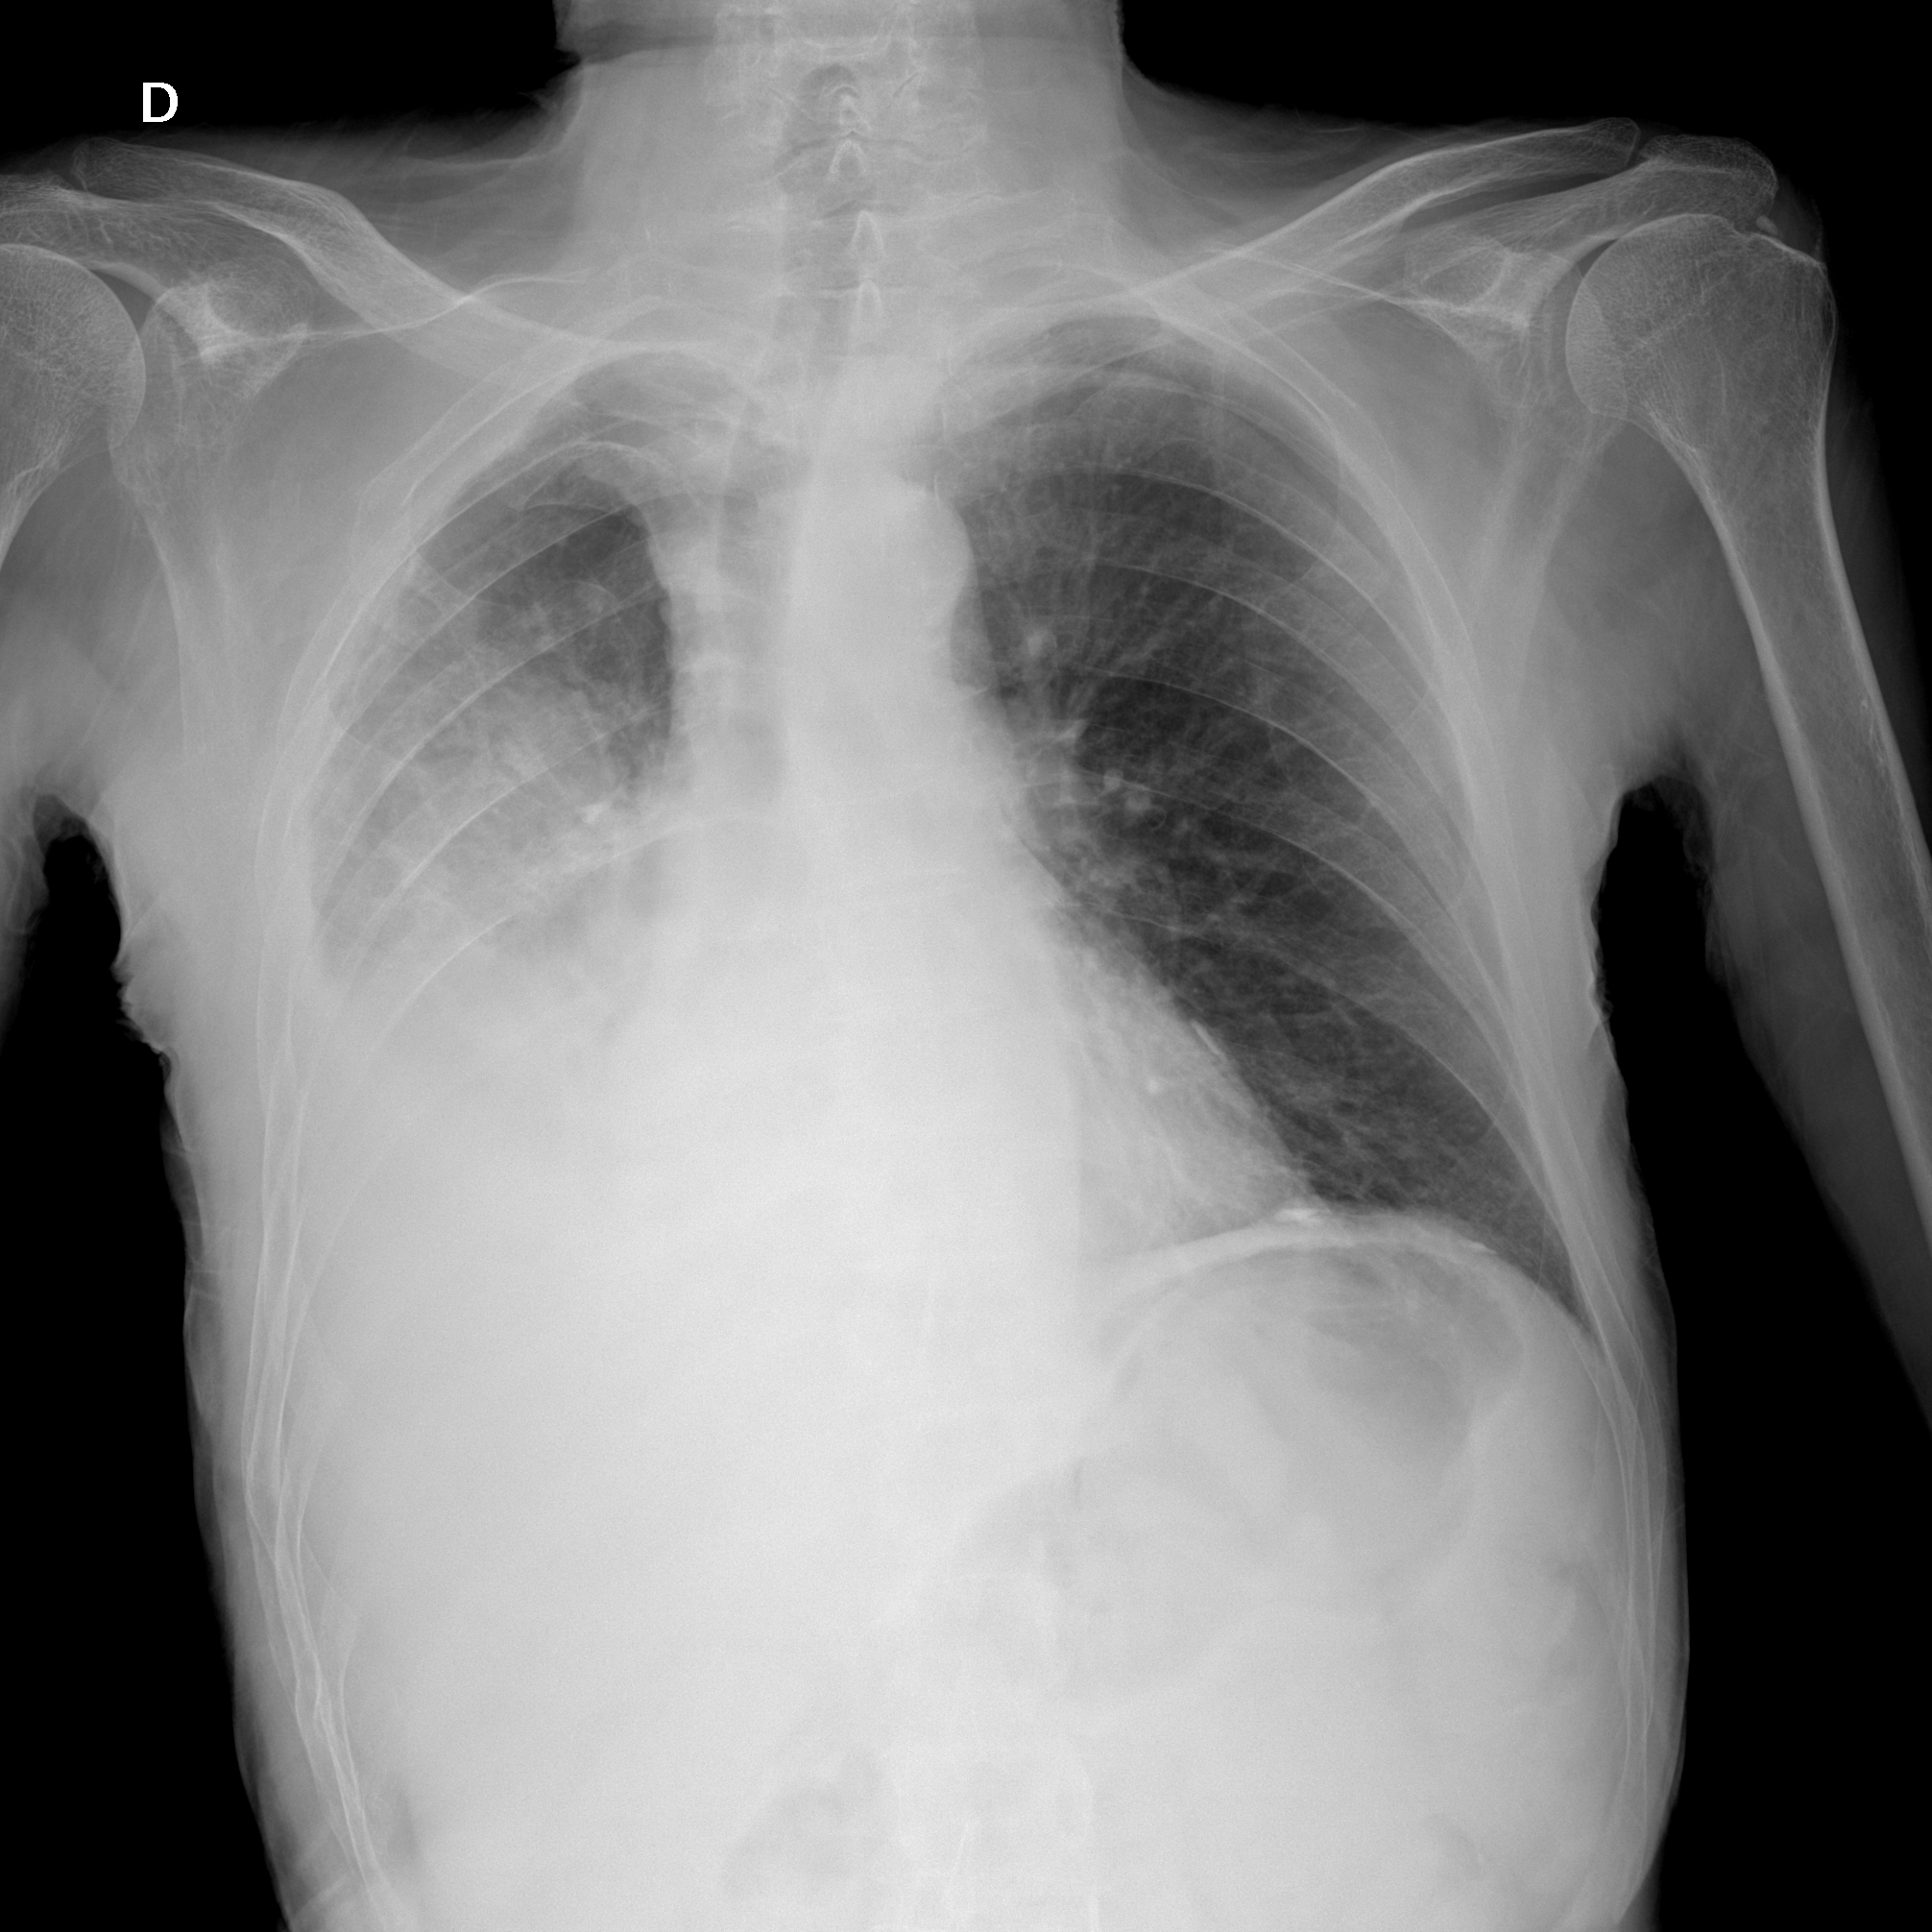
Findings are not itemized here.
{"exam": "CXR", "projection": "AP", "covid19_swab": "negative", "recorded_assessment": "radiological finding recorded"}